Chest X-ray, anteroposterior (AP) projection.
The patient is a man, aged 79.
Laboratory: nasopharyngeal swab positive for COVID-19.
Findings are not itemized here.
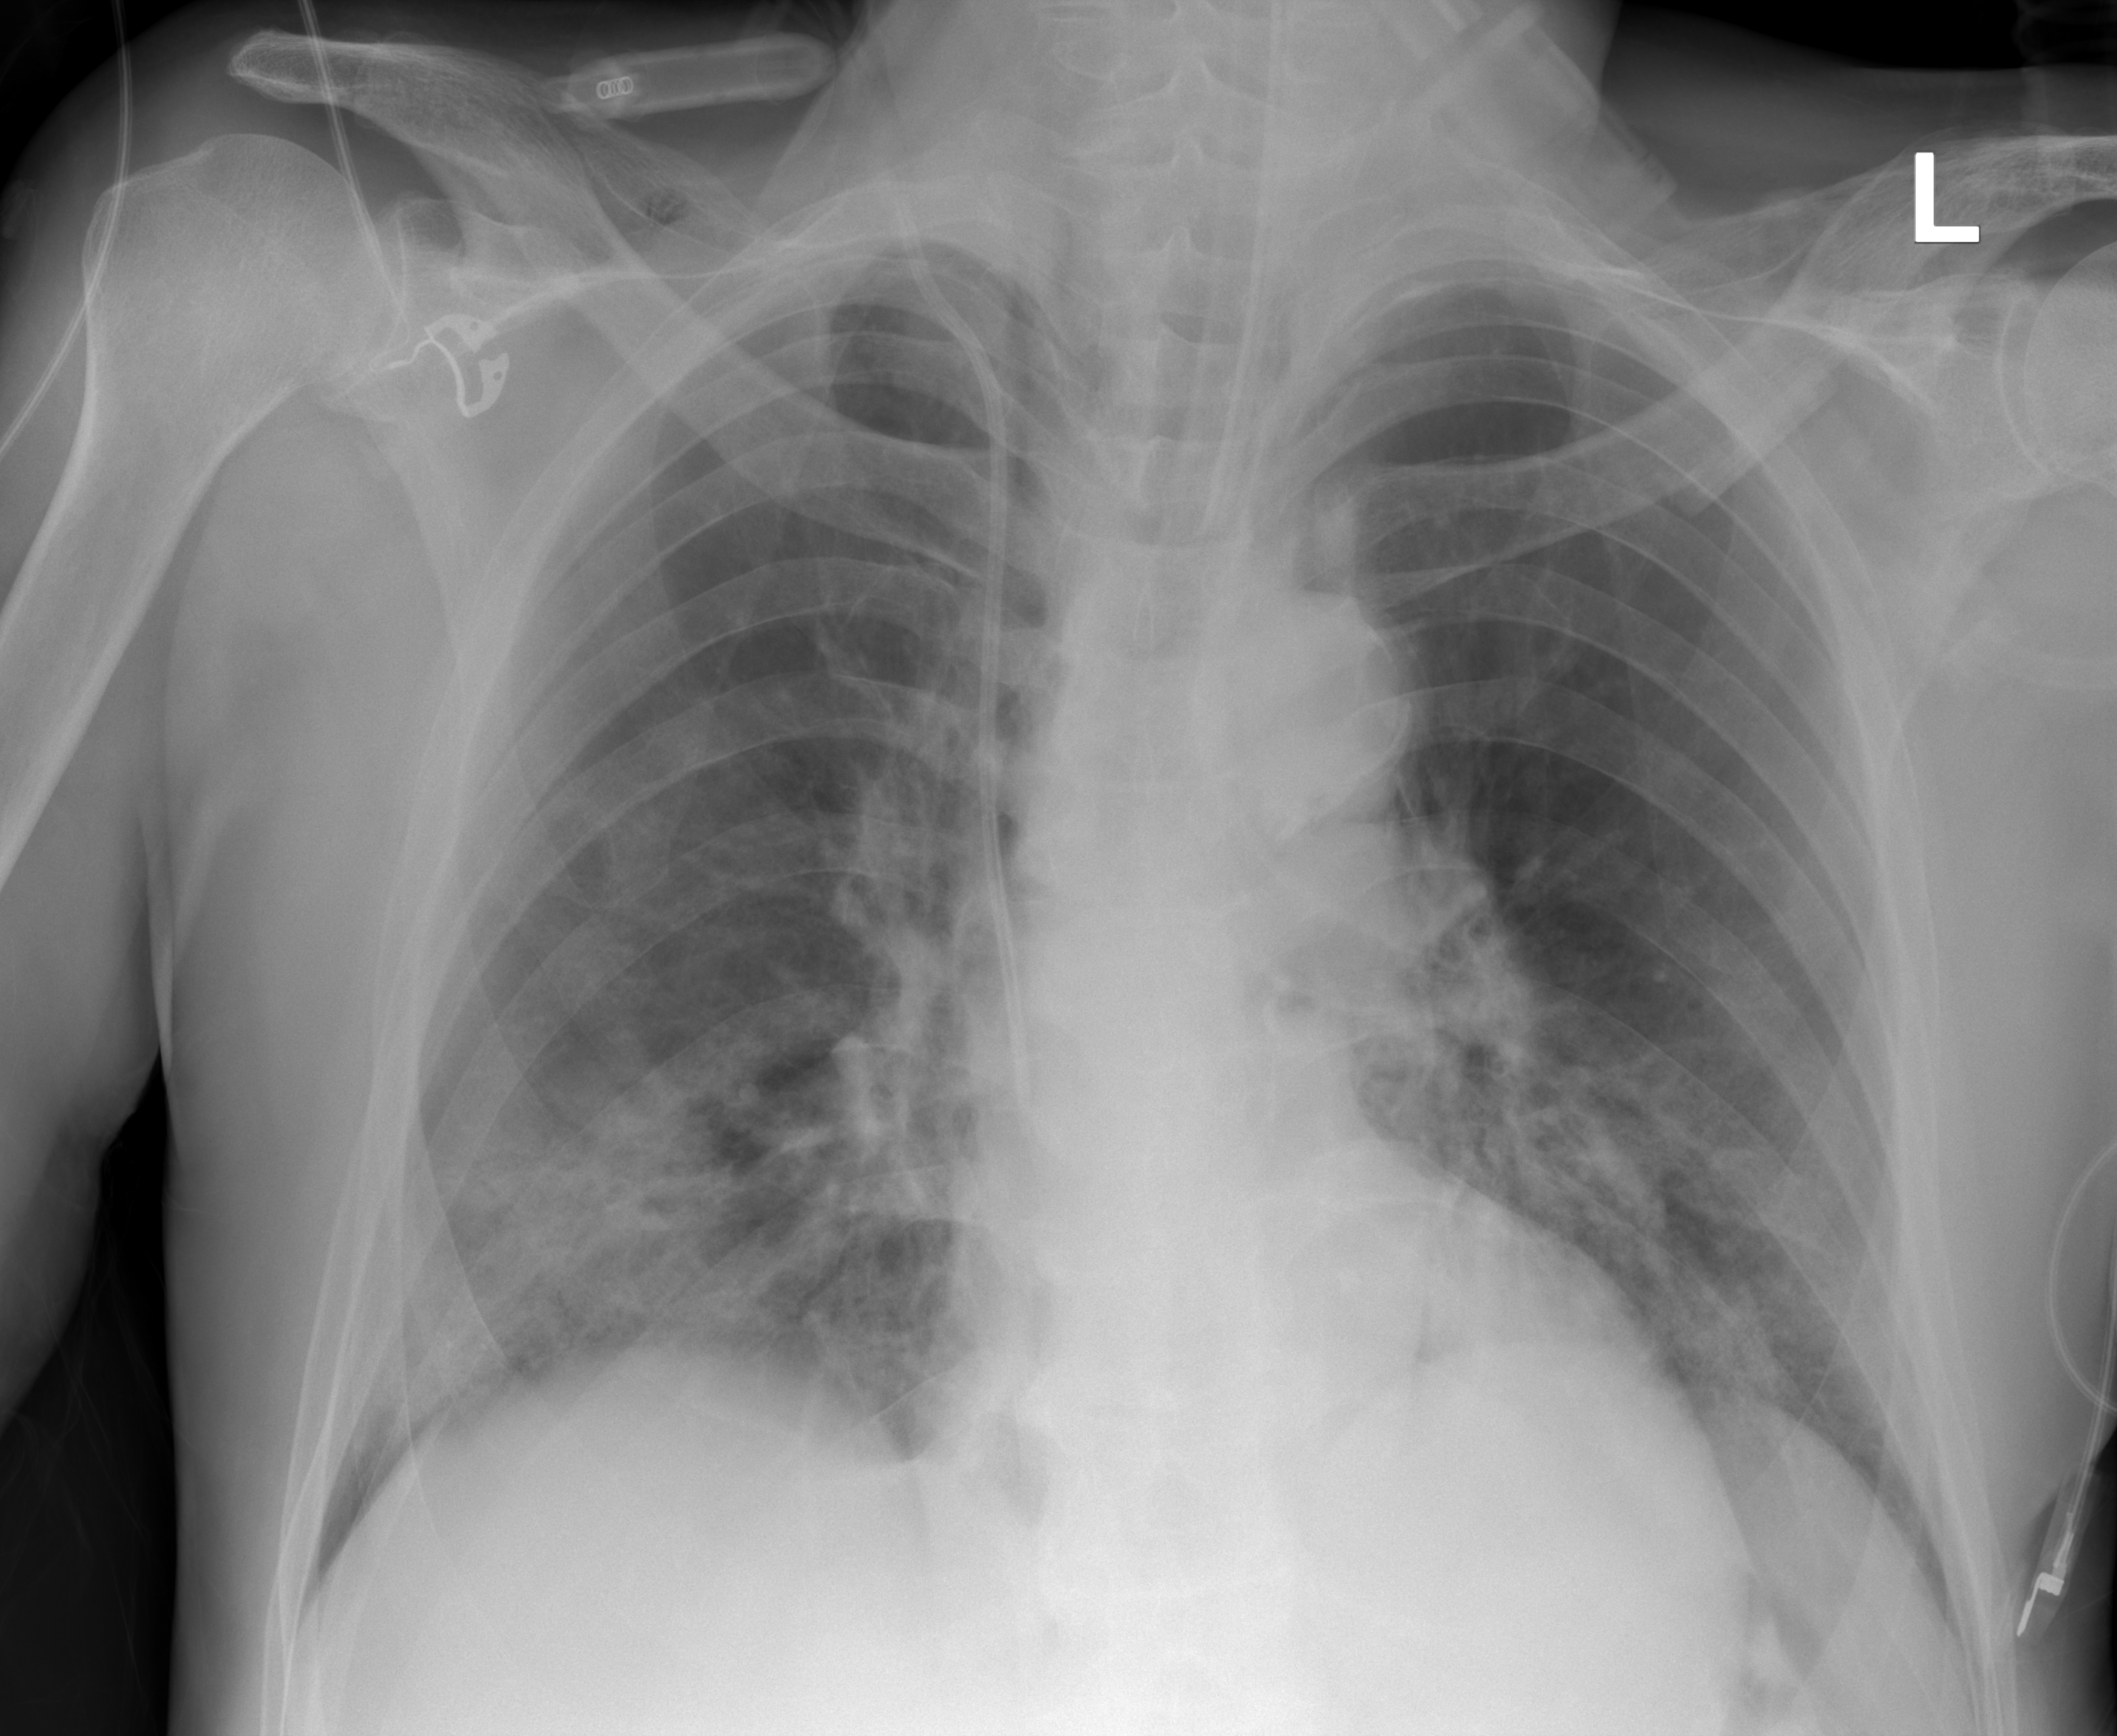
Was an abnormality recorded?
Yes. A radiological abnormality was recorded.